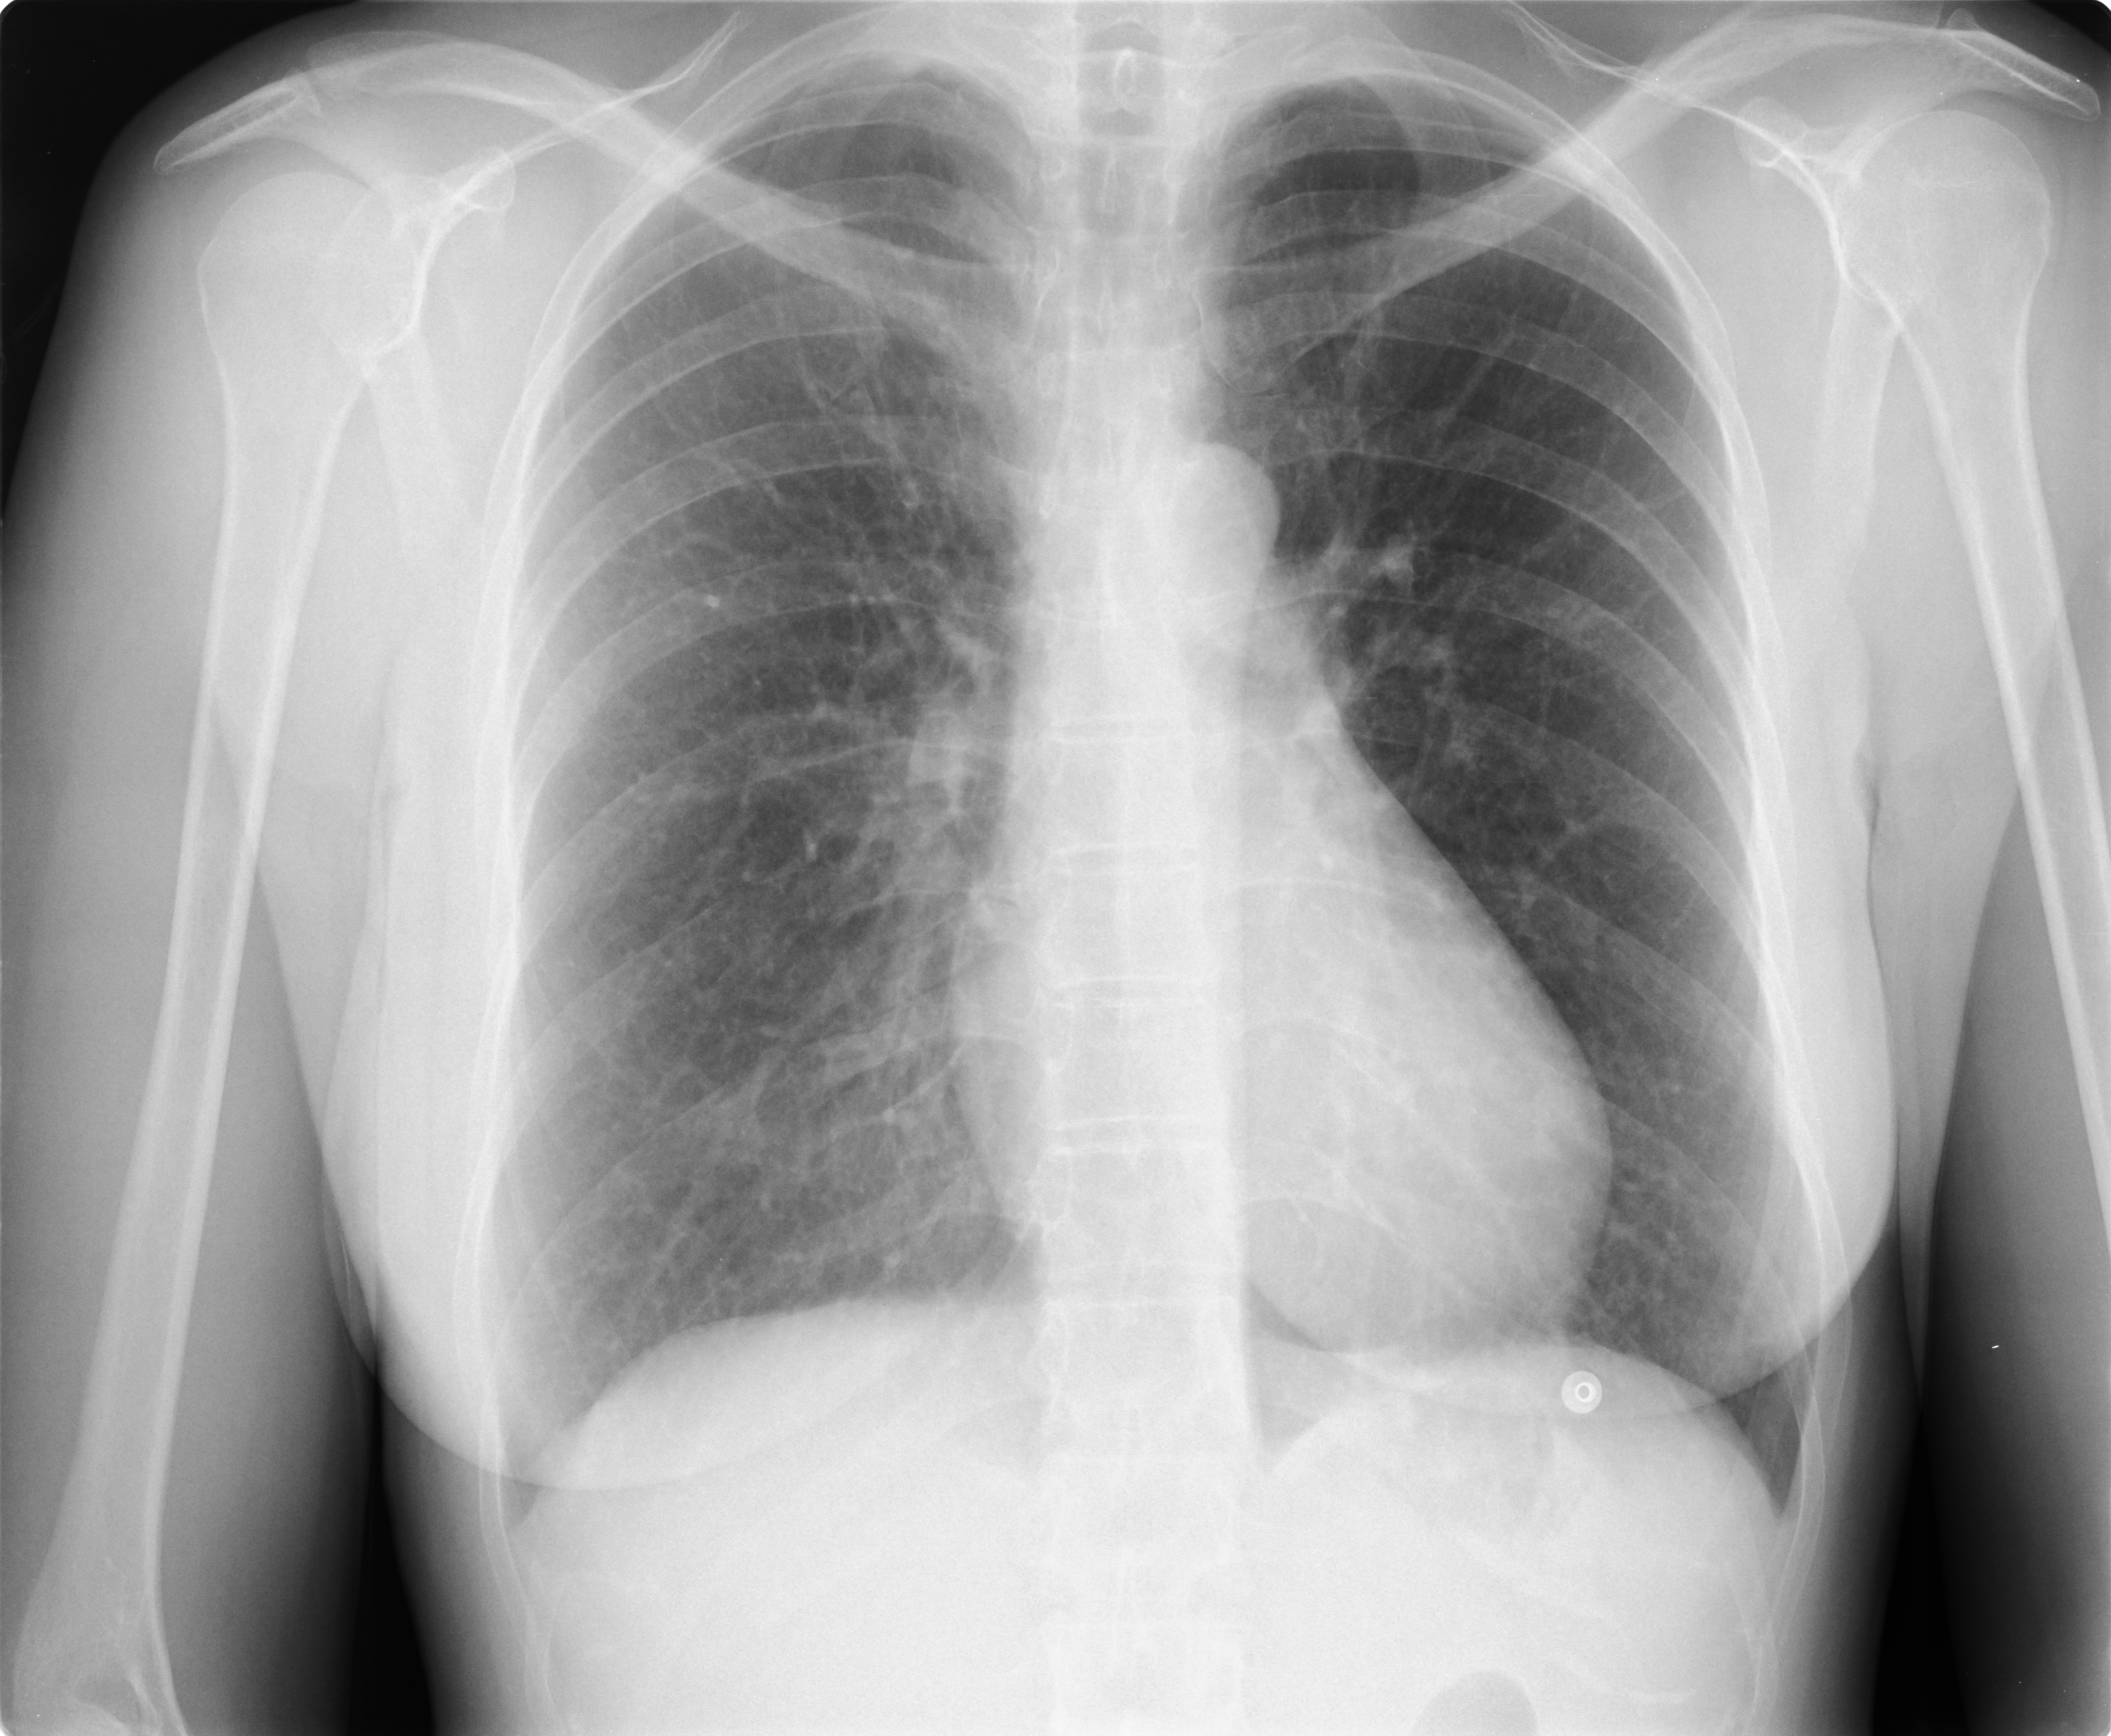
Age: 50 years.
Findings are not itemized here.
Study: chest radiograph
Patient sex: female
Radiologists' label: no apparent lung finding recorded
SARS-CoV-2 swab result: positive